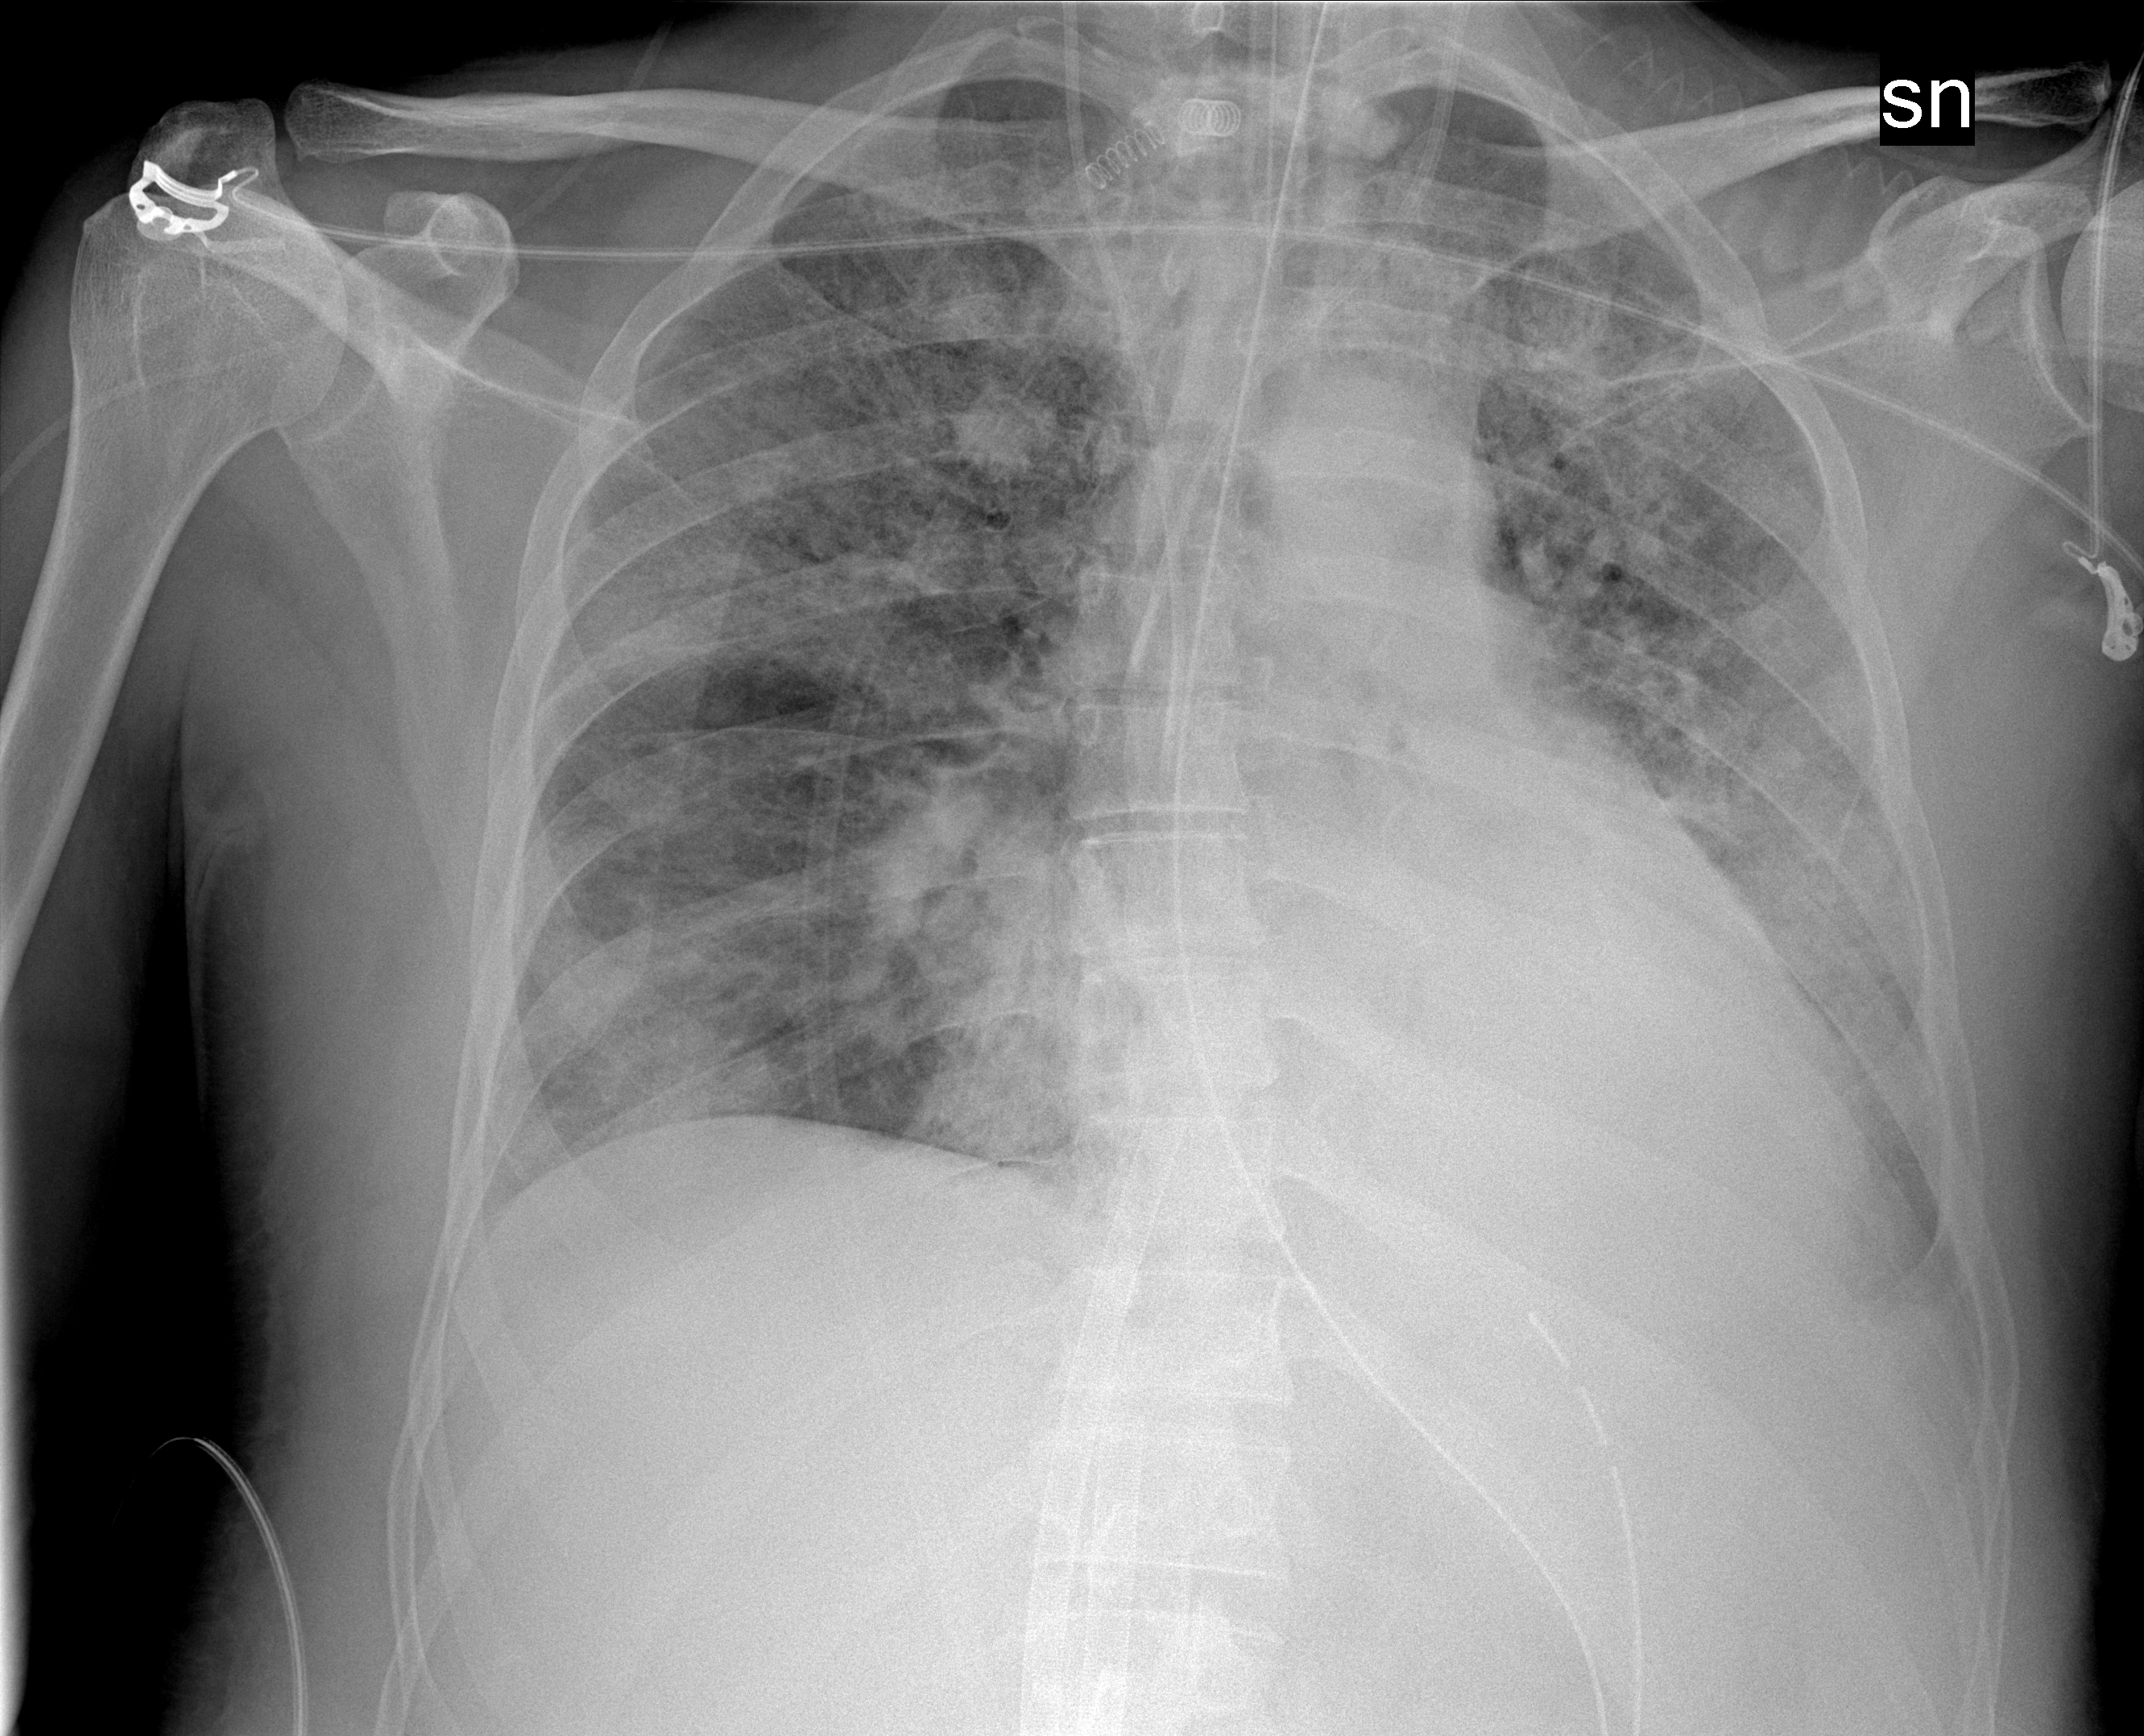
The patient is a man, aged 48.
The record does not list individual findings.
Chest radiograph, AP view.
The examination was labelled abnormal by radiologists.
The nasopharyngeal swab was positive for SARS-CoV-2.